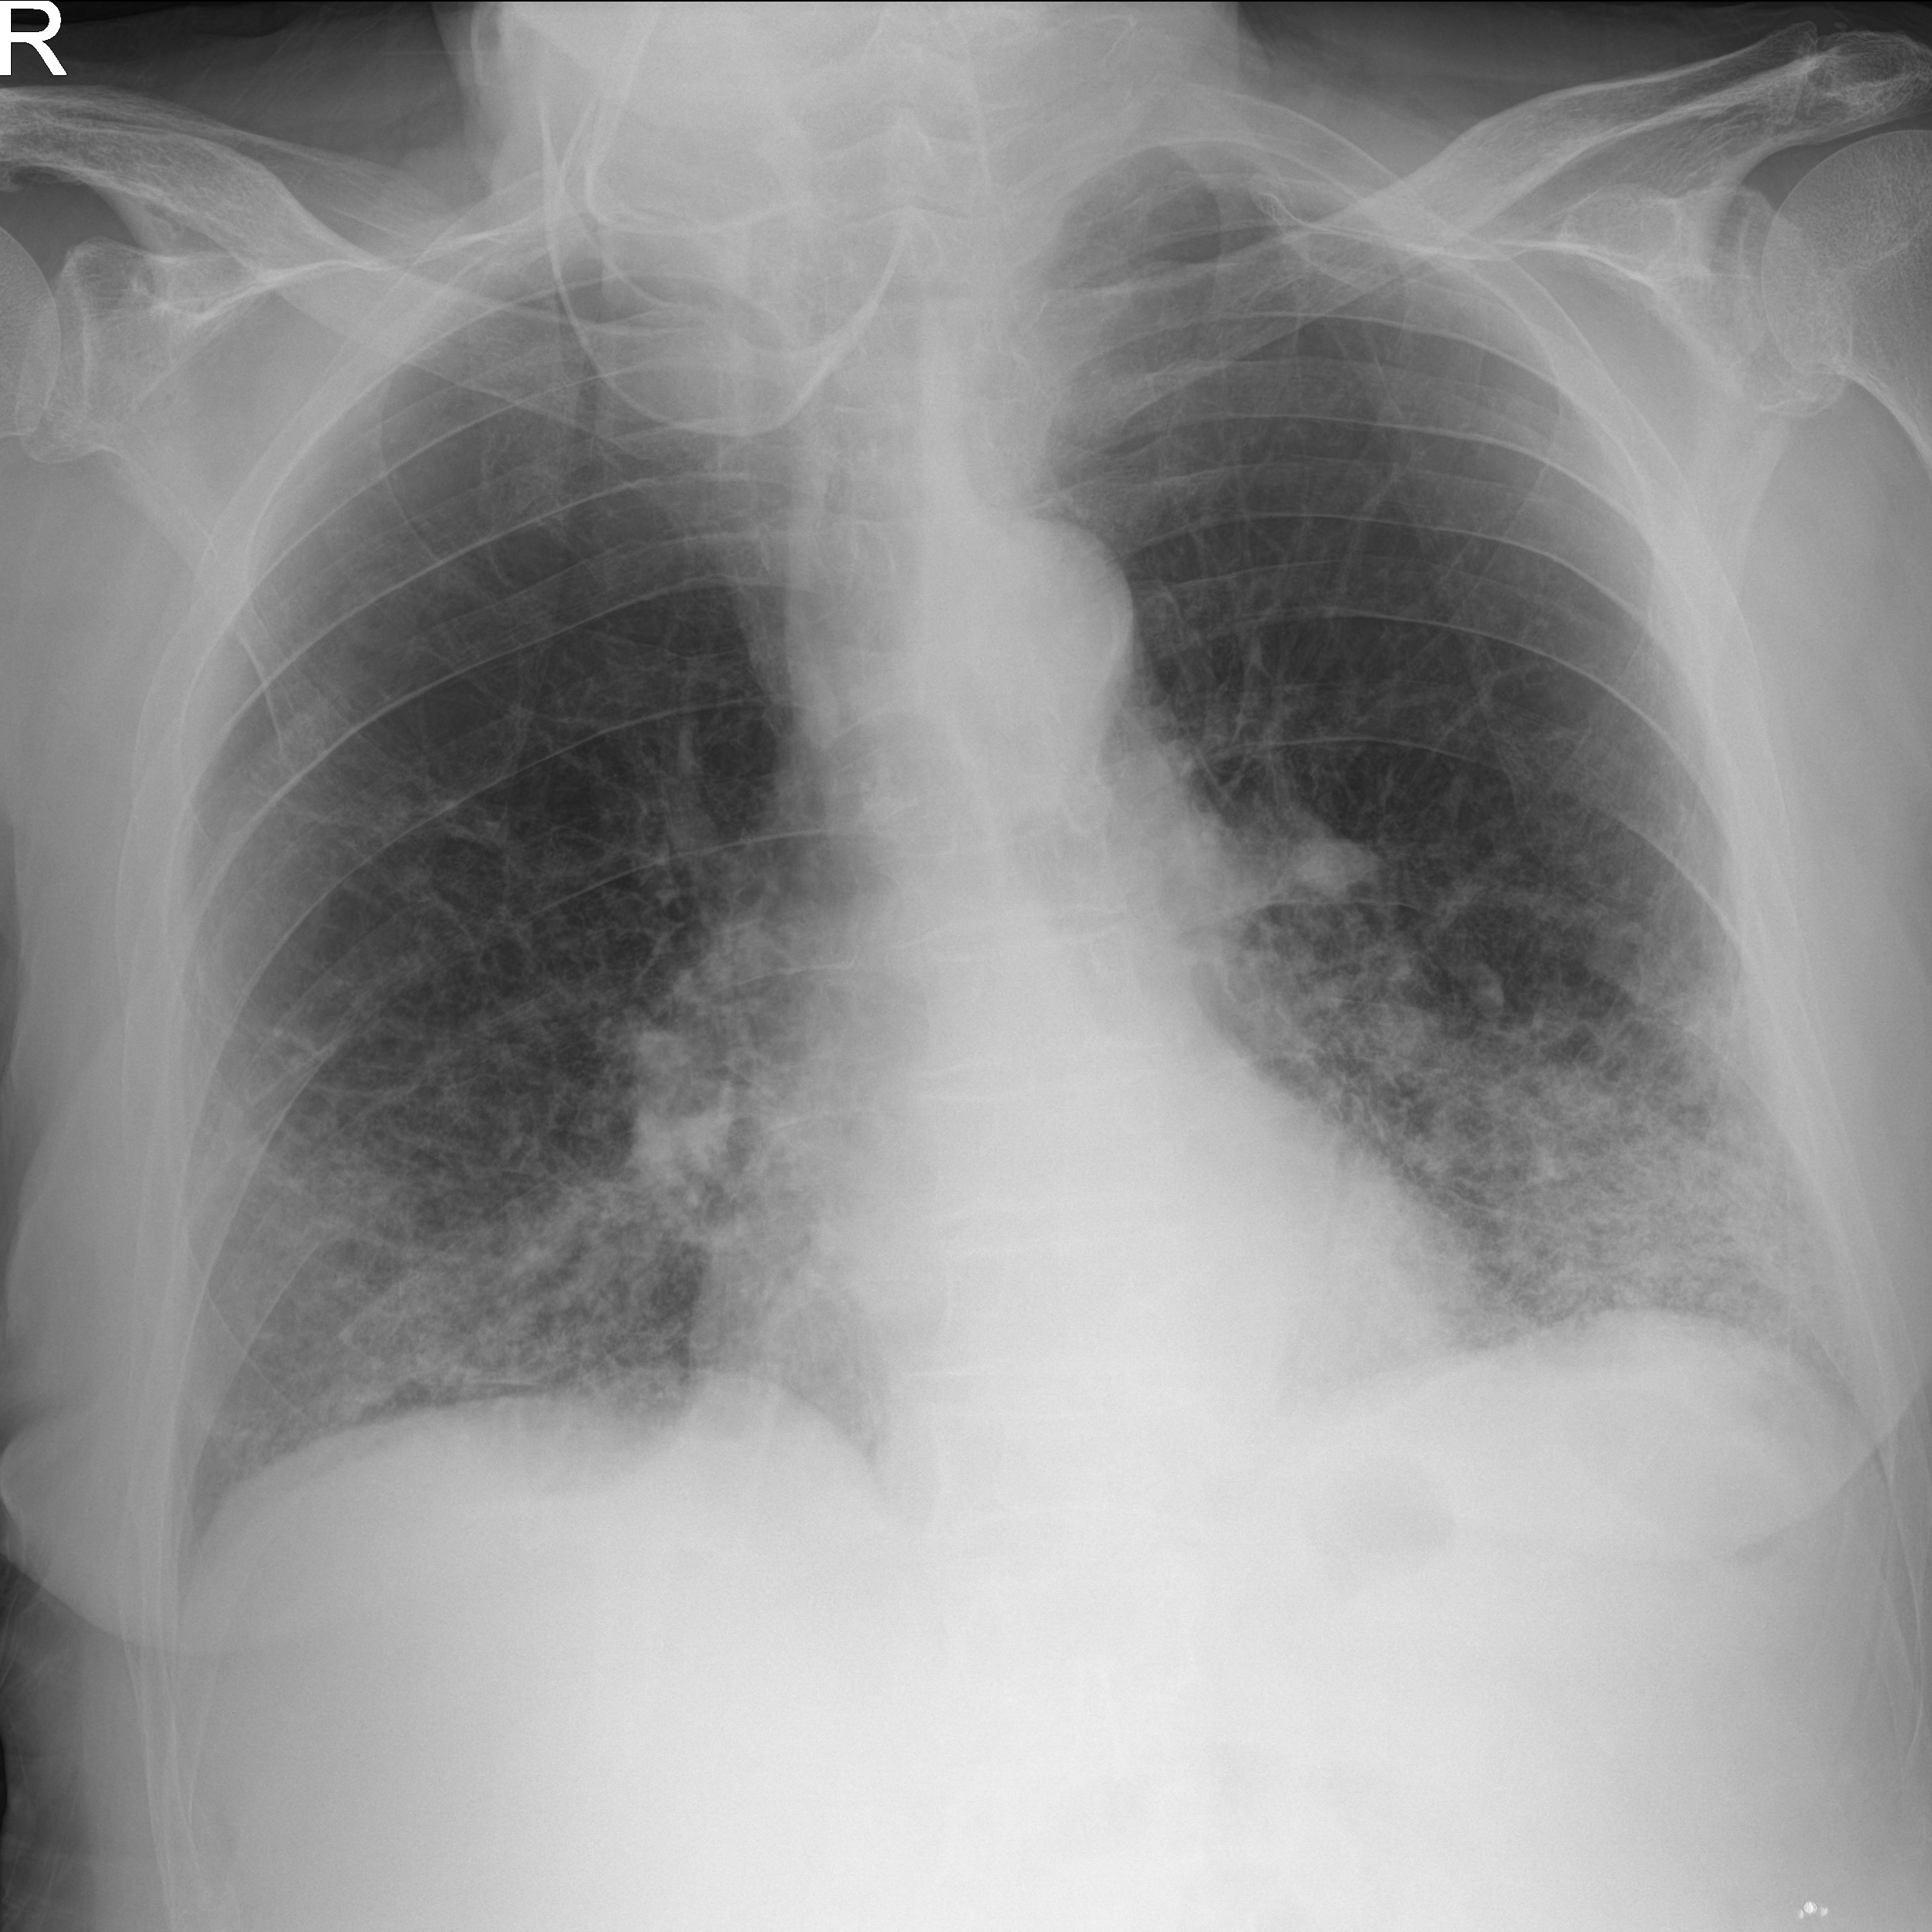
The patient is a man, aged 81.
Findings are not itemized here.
CXR, AP.
The nasopharyngeal swab was positive for SARS-CoV-2.